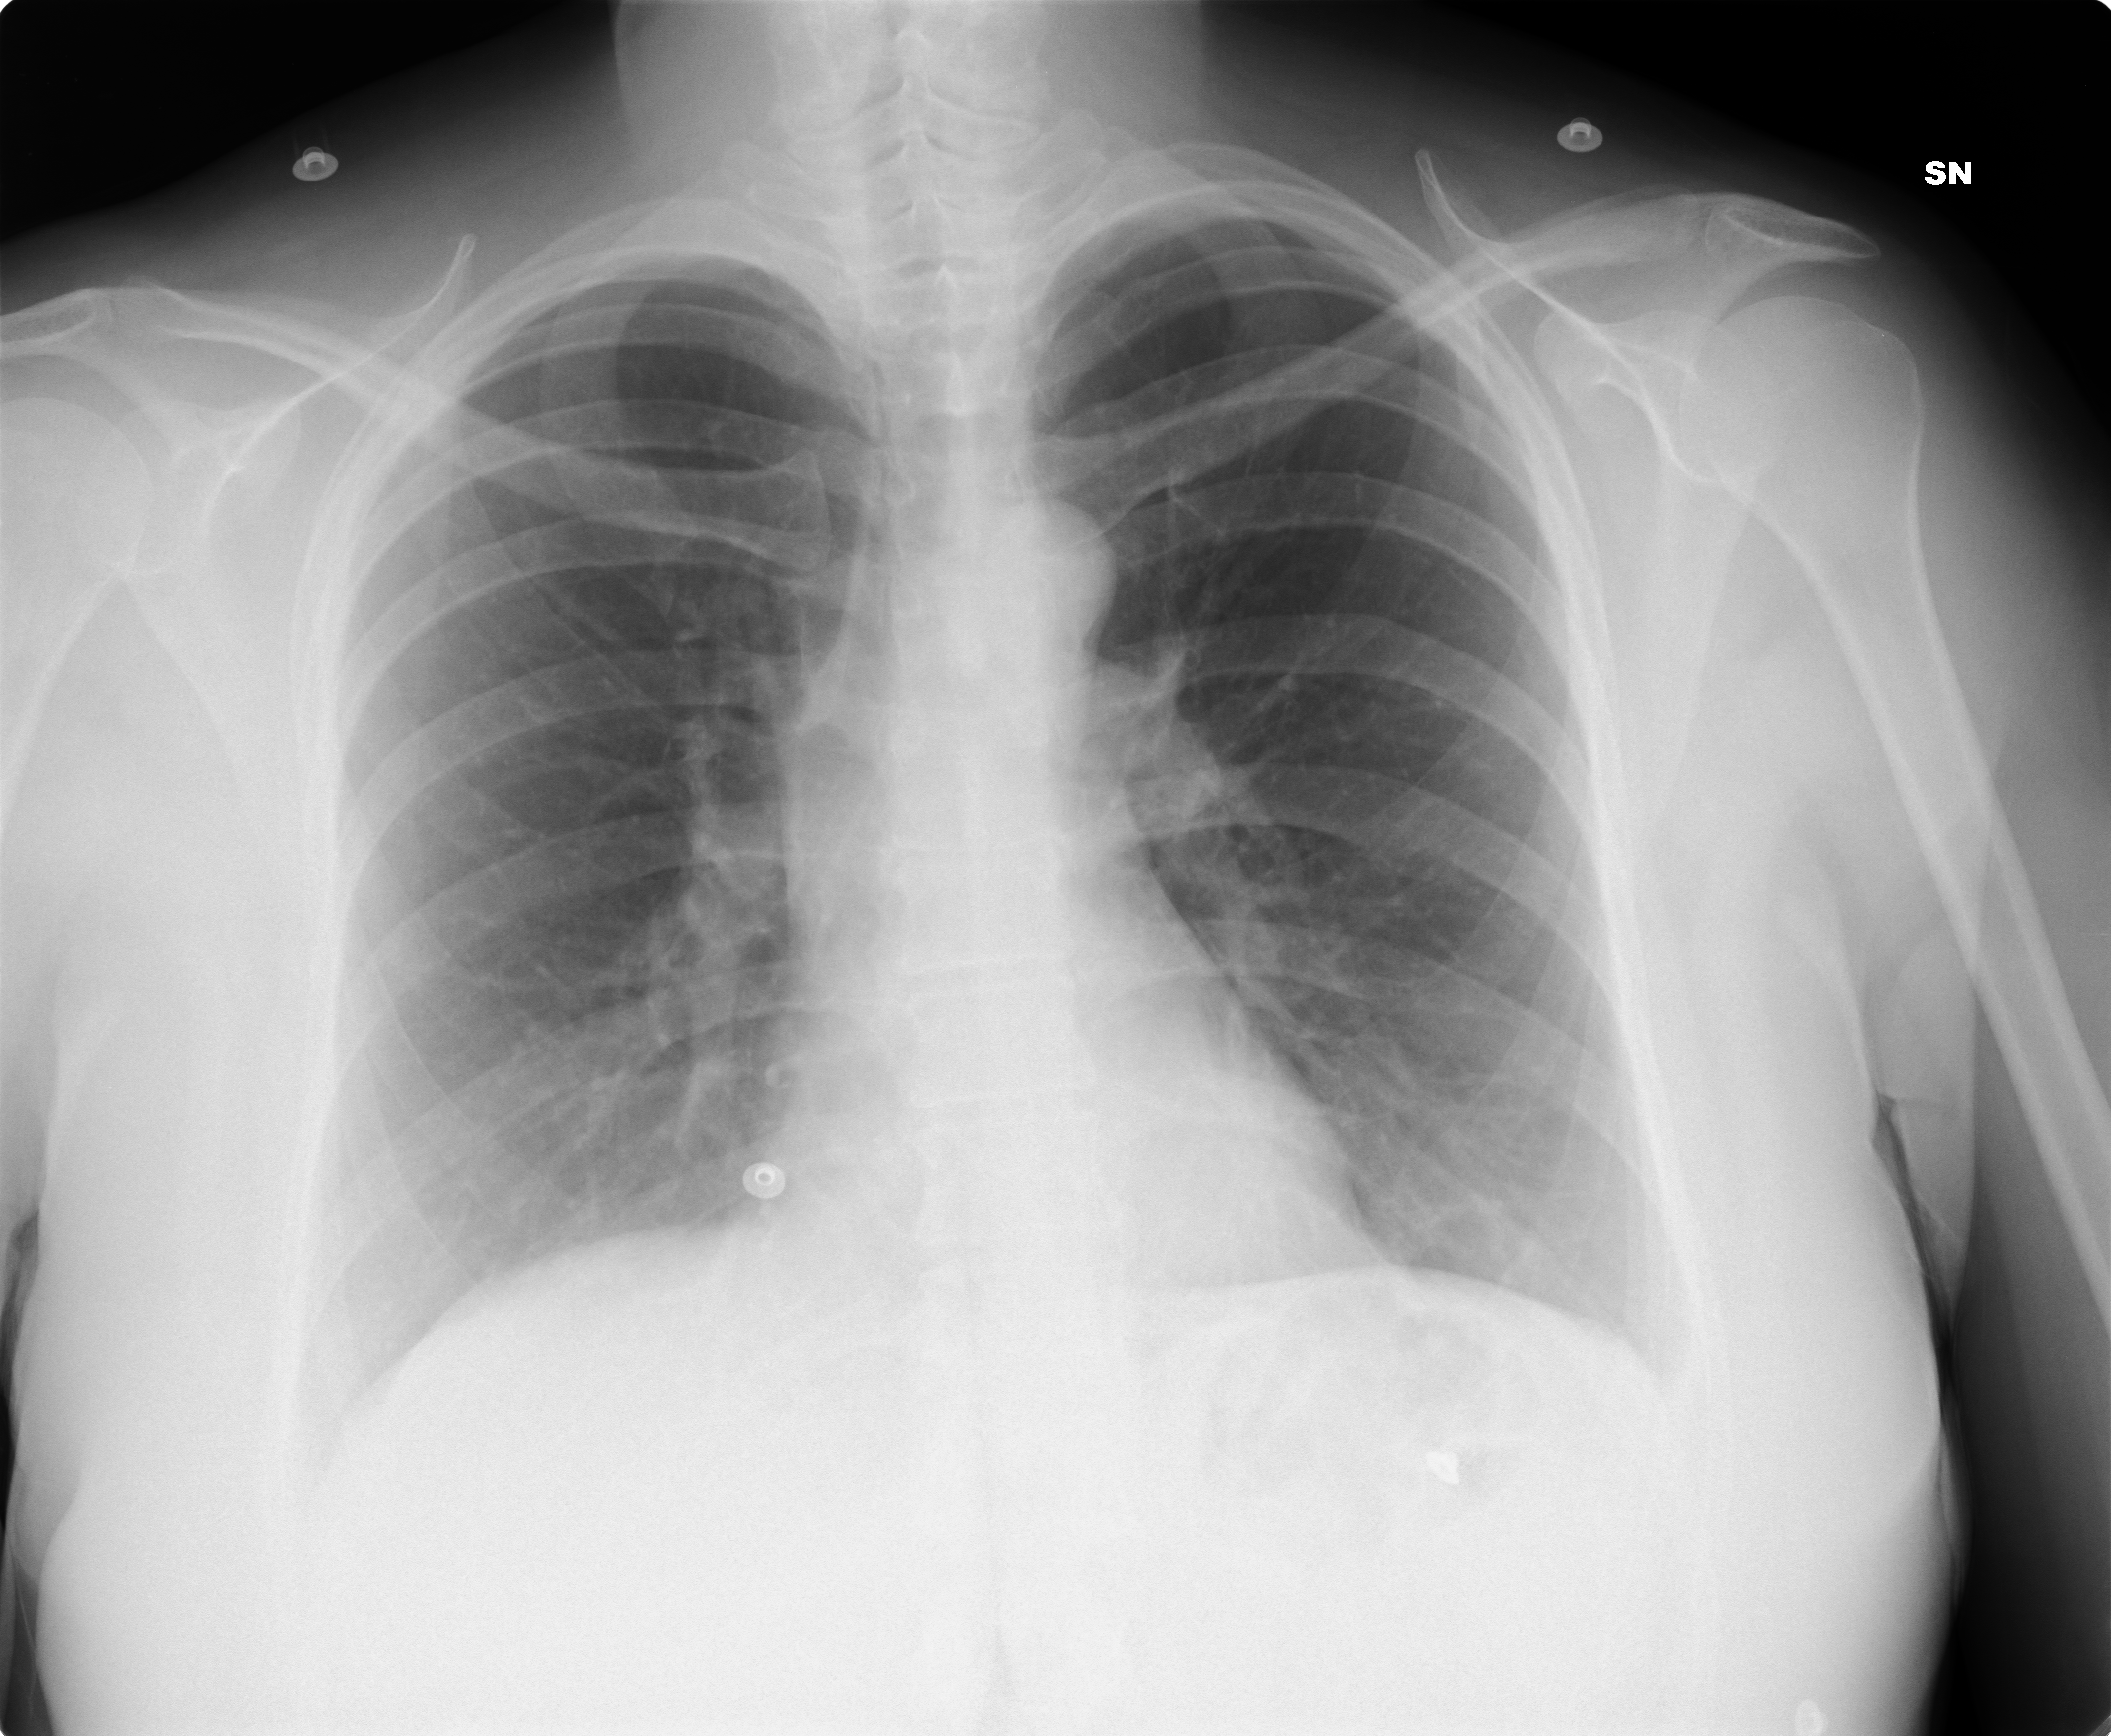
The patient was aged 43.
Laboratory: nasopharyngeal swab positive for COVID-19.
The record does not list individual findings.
Examination: chest radiograph
Sex: female
Radiologist review: no apparent lung abnormality